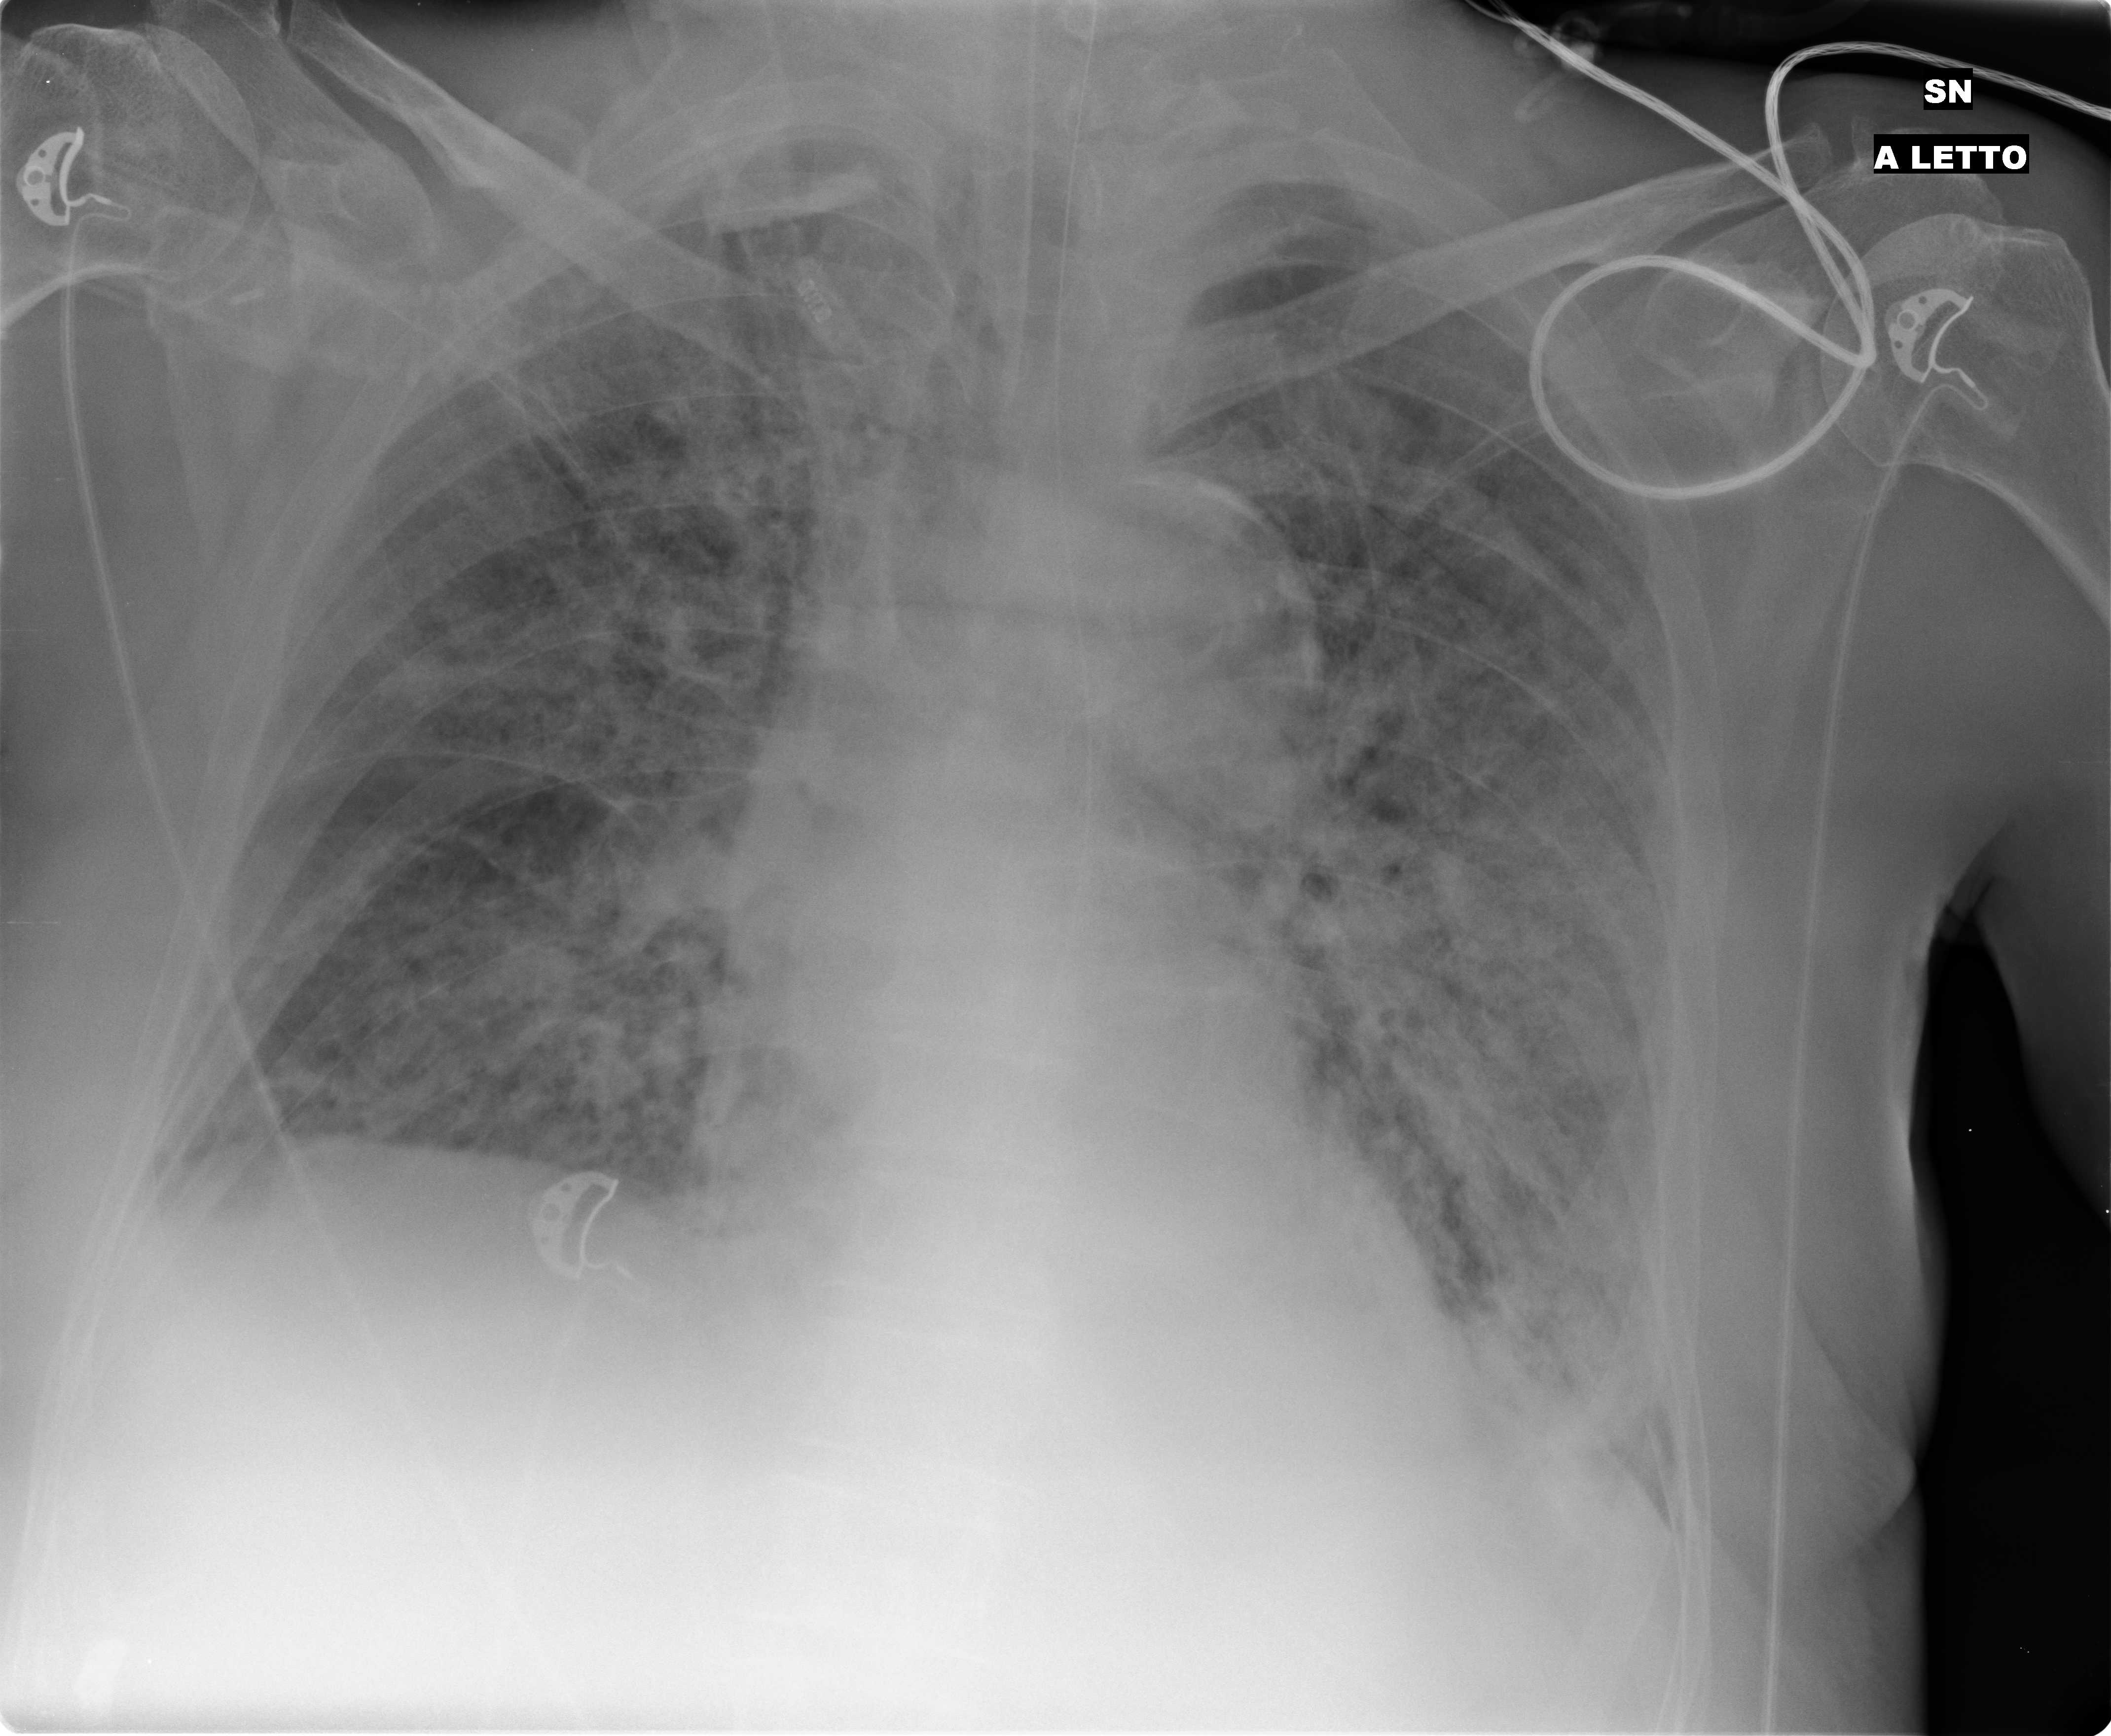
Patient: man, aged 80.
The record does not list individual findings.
Radiograph of the thorax.
The patient tested positive for COVID-19 on a nasopharyngeal swab.
On radiologist review, at least one radiological finding was present.